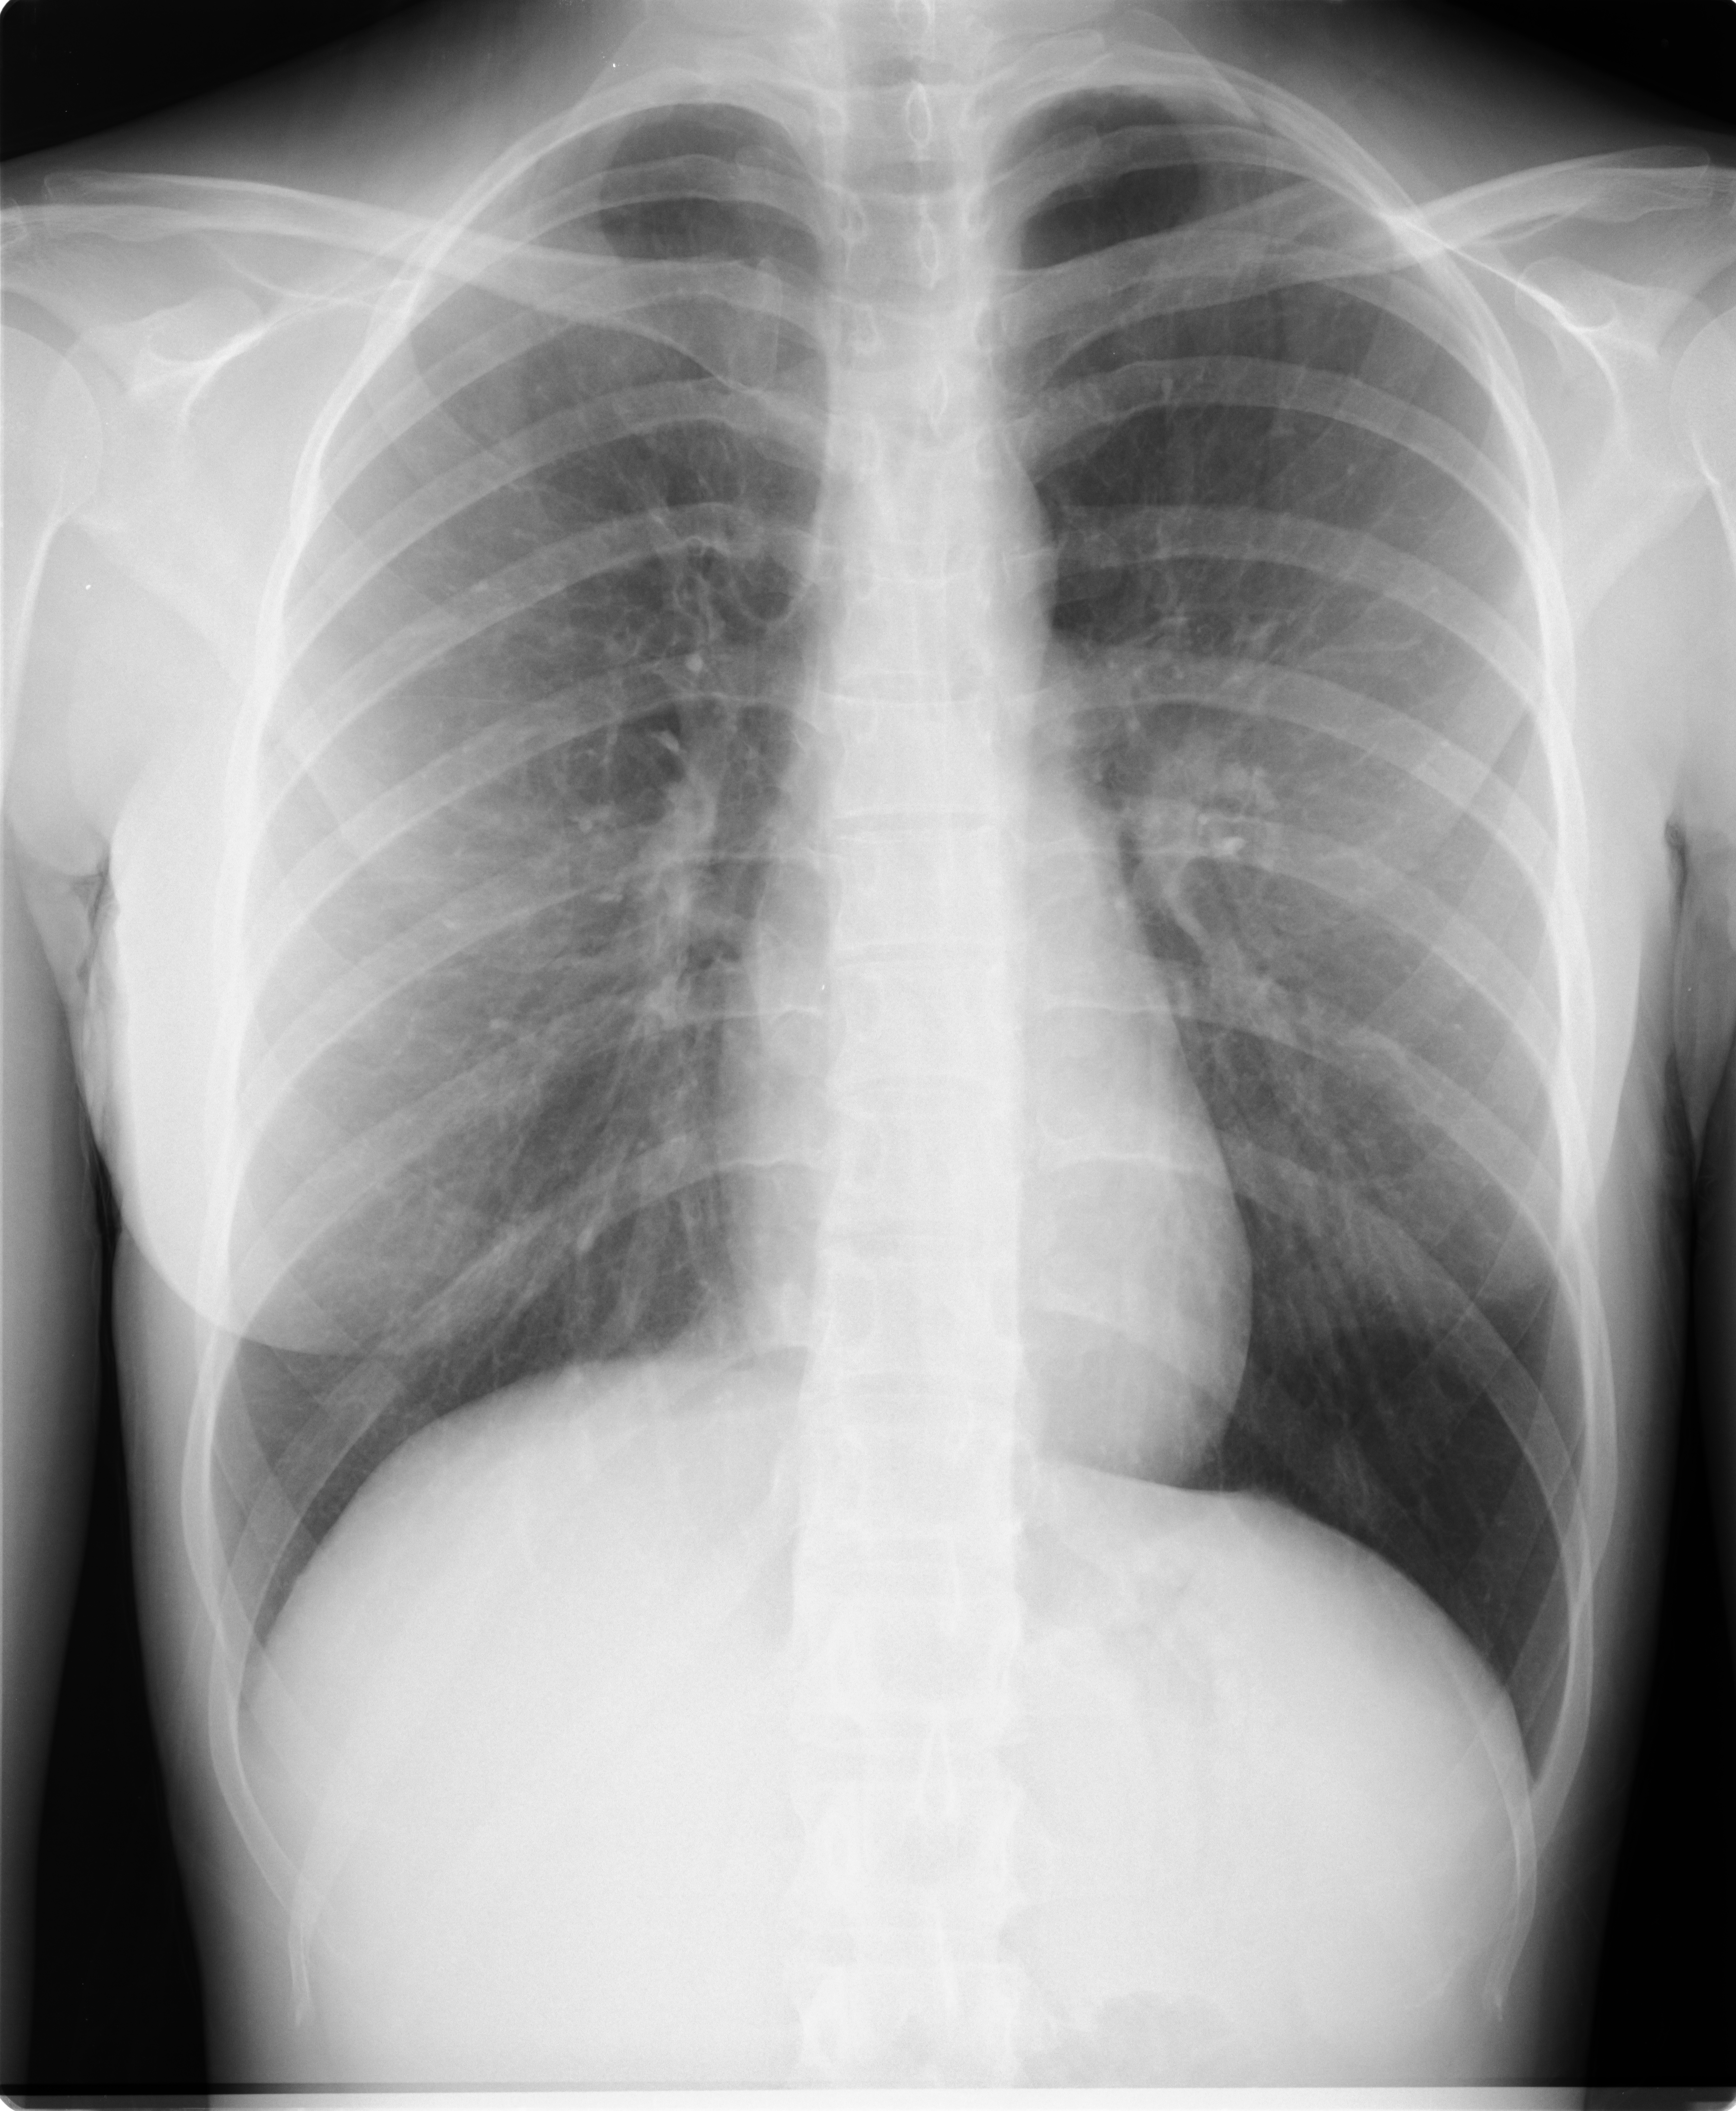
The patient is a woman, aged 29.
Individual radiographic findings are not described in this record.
Chest X-ray.
Radiologists recorded no apparent lung abnormality.
Laboratory testing of a nasopharyngeal swab was negative for SARS-CoV-2.